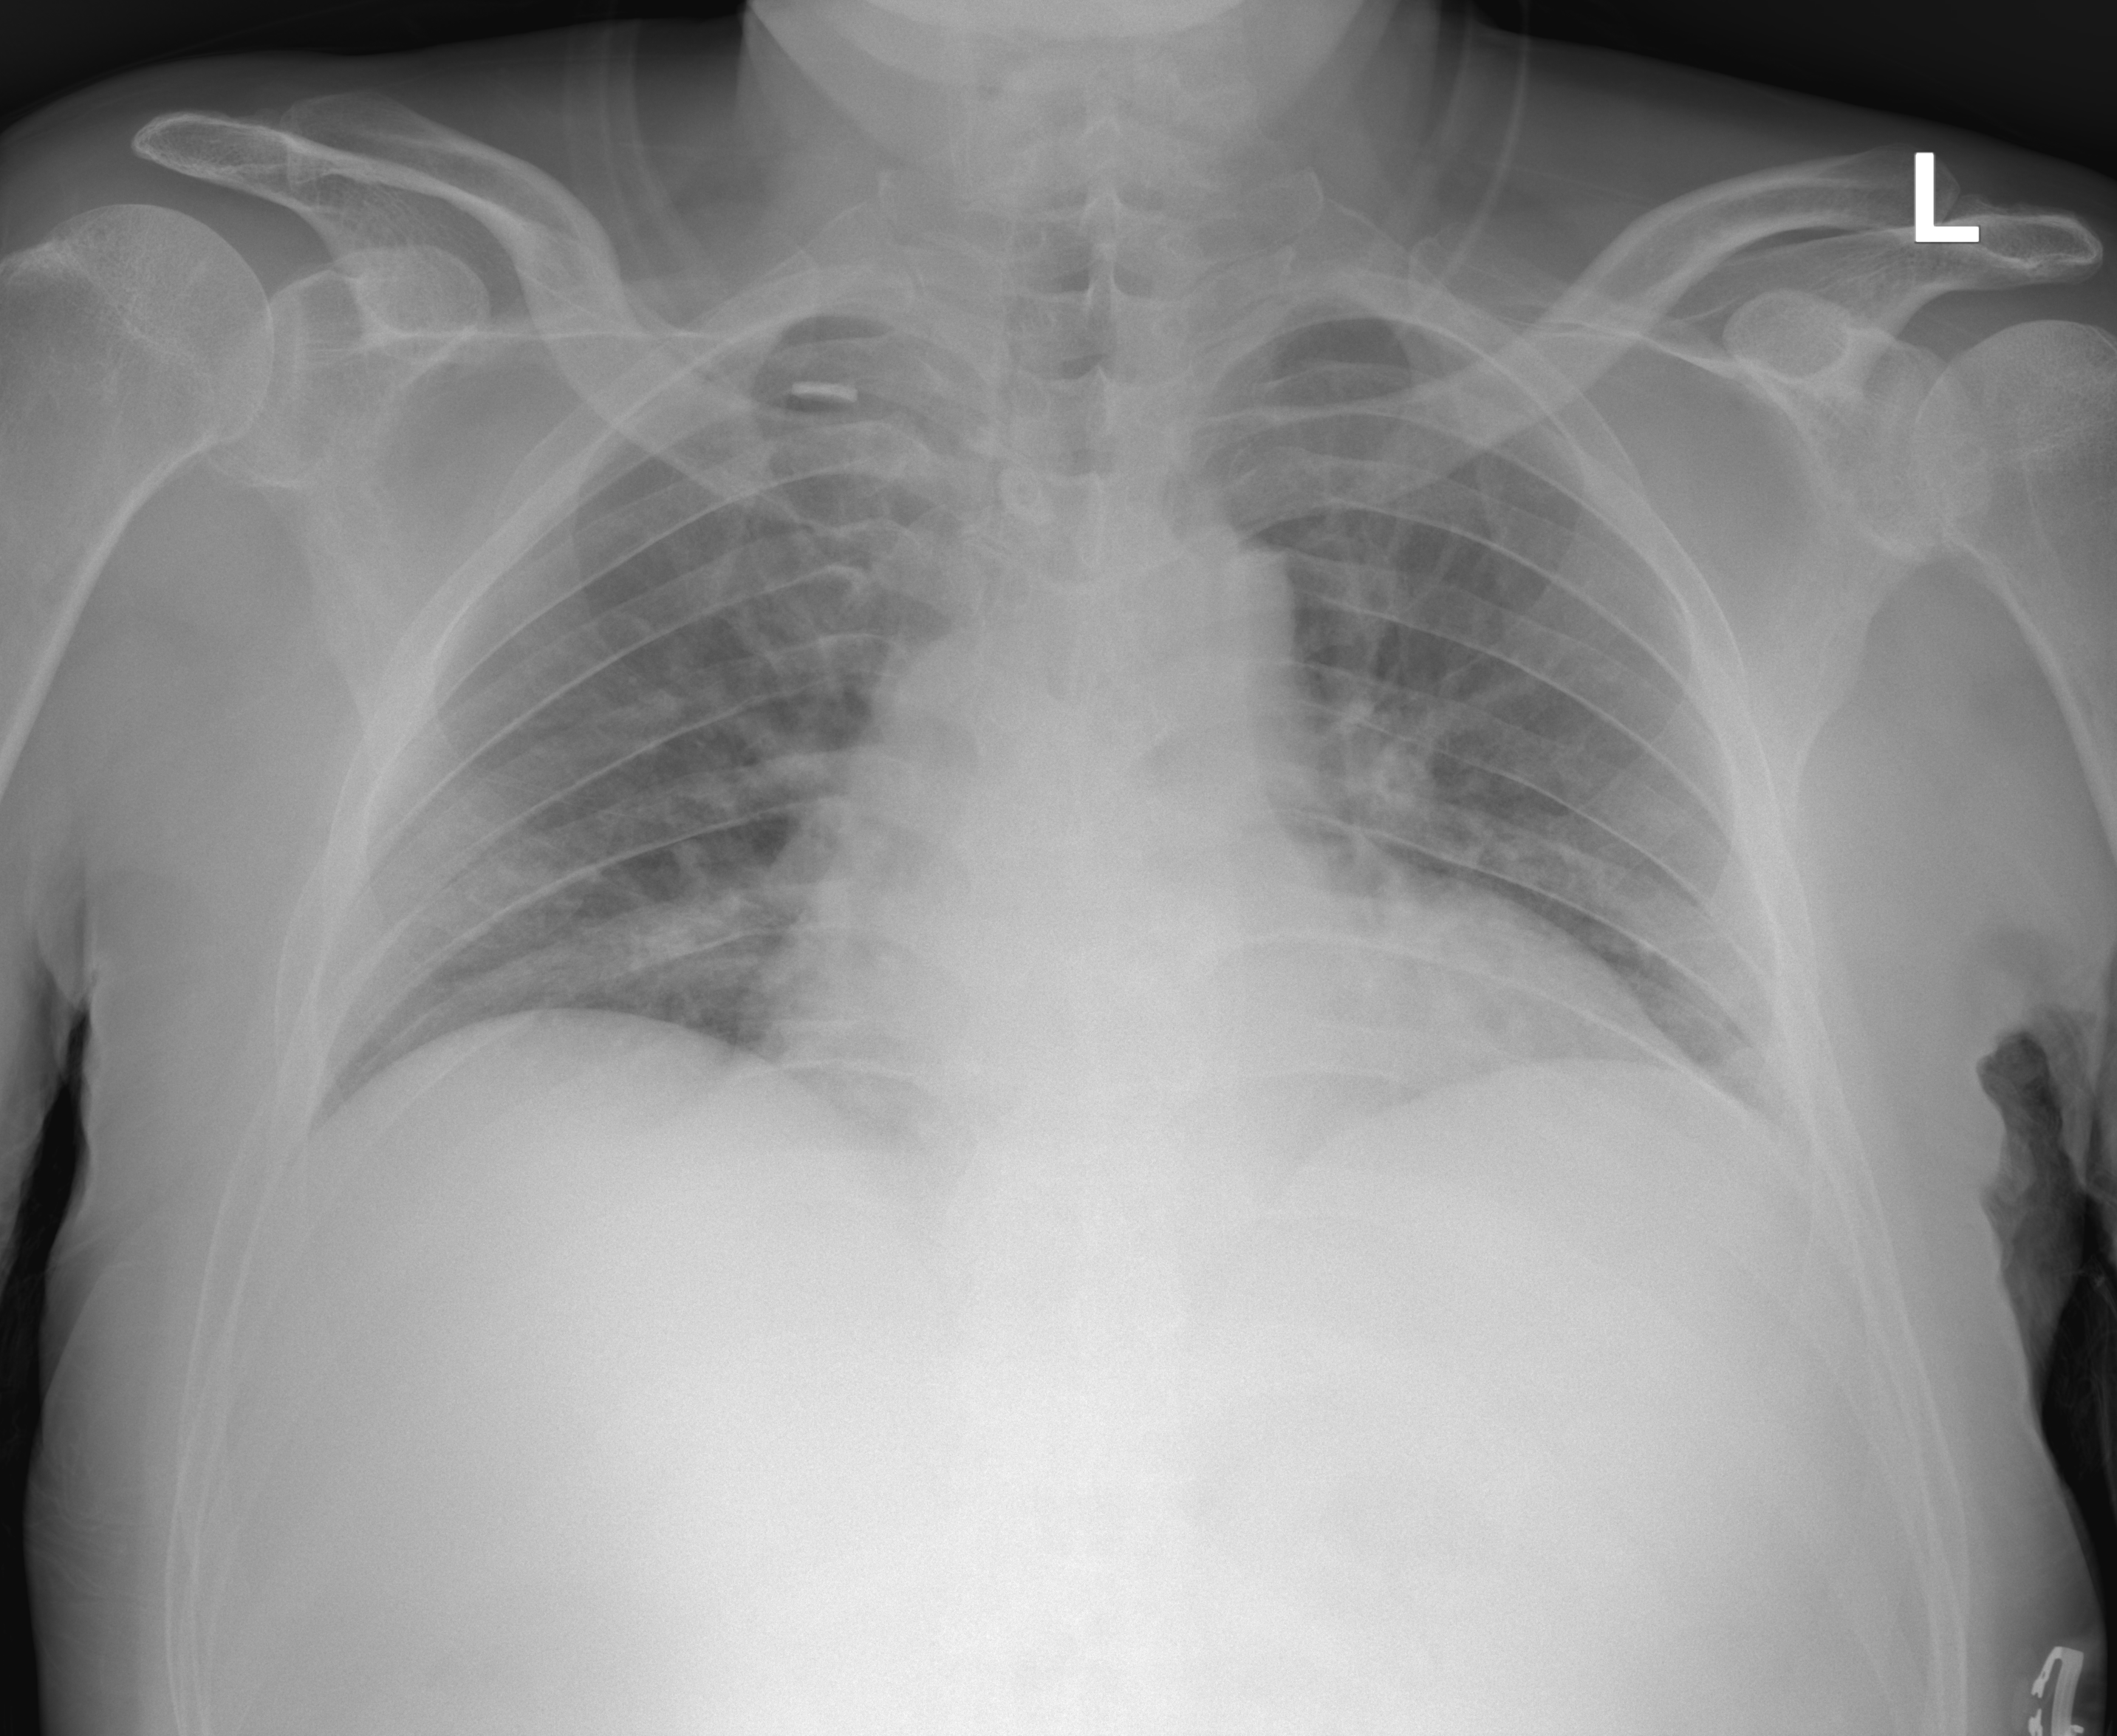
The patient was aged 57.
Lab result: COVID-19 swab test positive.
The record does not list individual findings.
Study: chest X-ray
View: AP (anteroposterior)
Patient sex: male
Finding label: radiological finding recorded